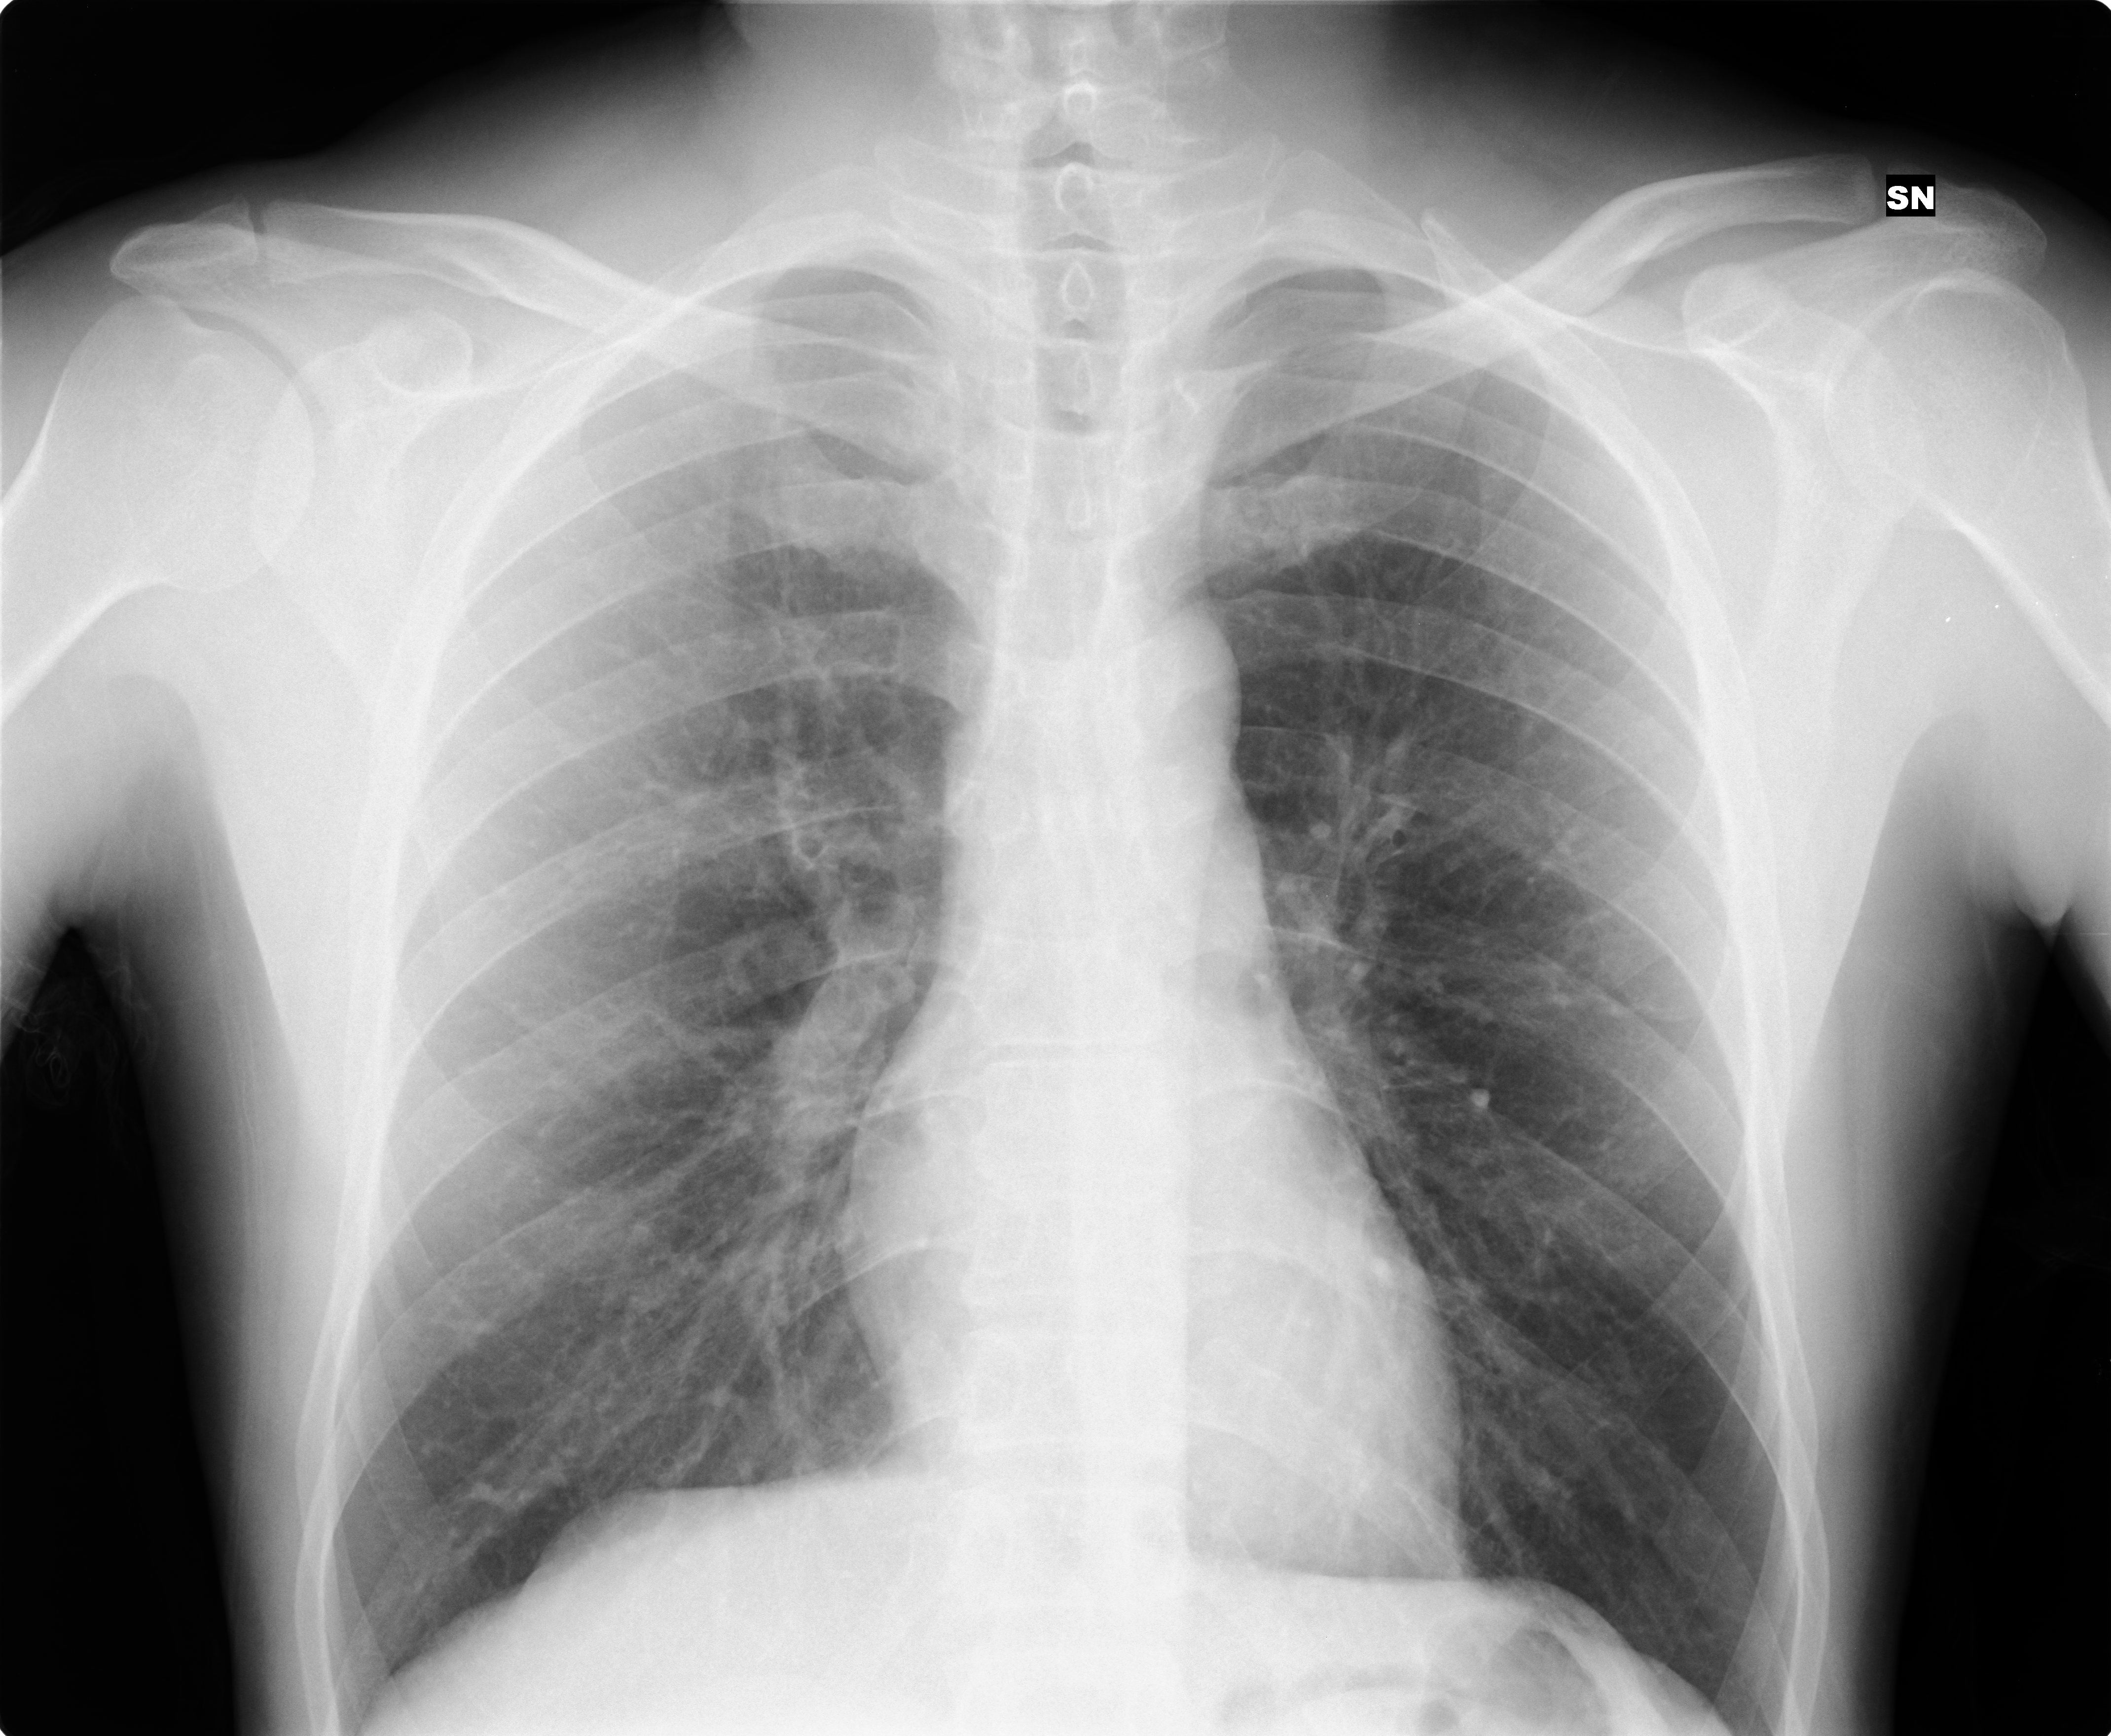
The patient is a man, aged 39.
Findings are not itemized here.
Radiograph of the thorax.
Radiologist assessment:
No apparent lung pathology.
SARS-CoV-2 swab:
Negative (virus not detected).